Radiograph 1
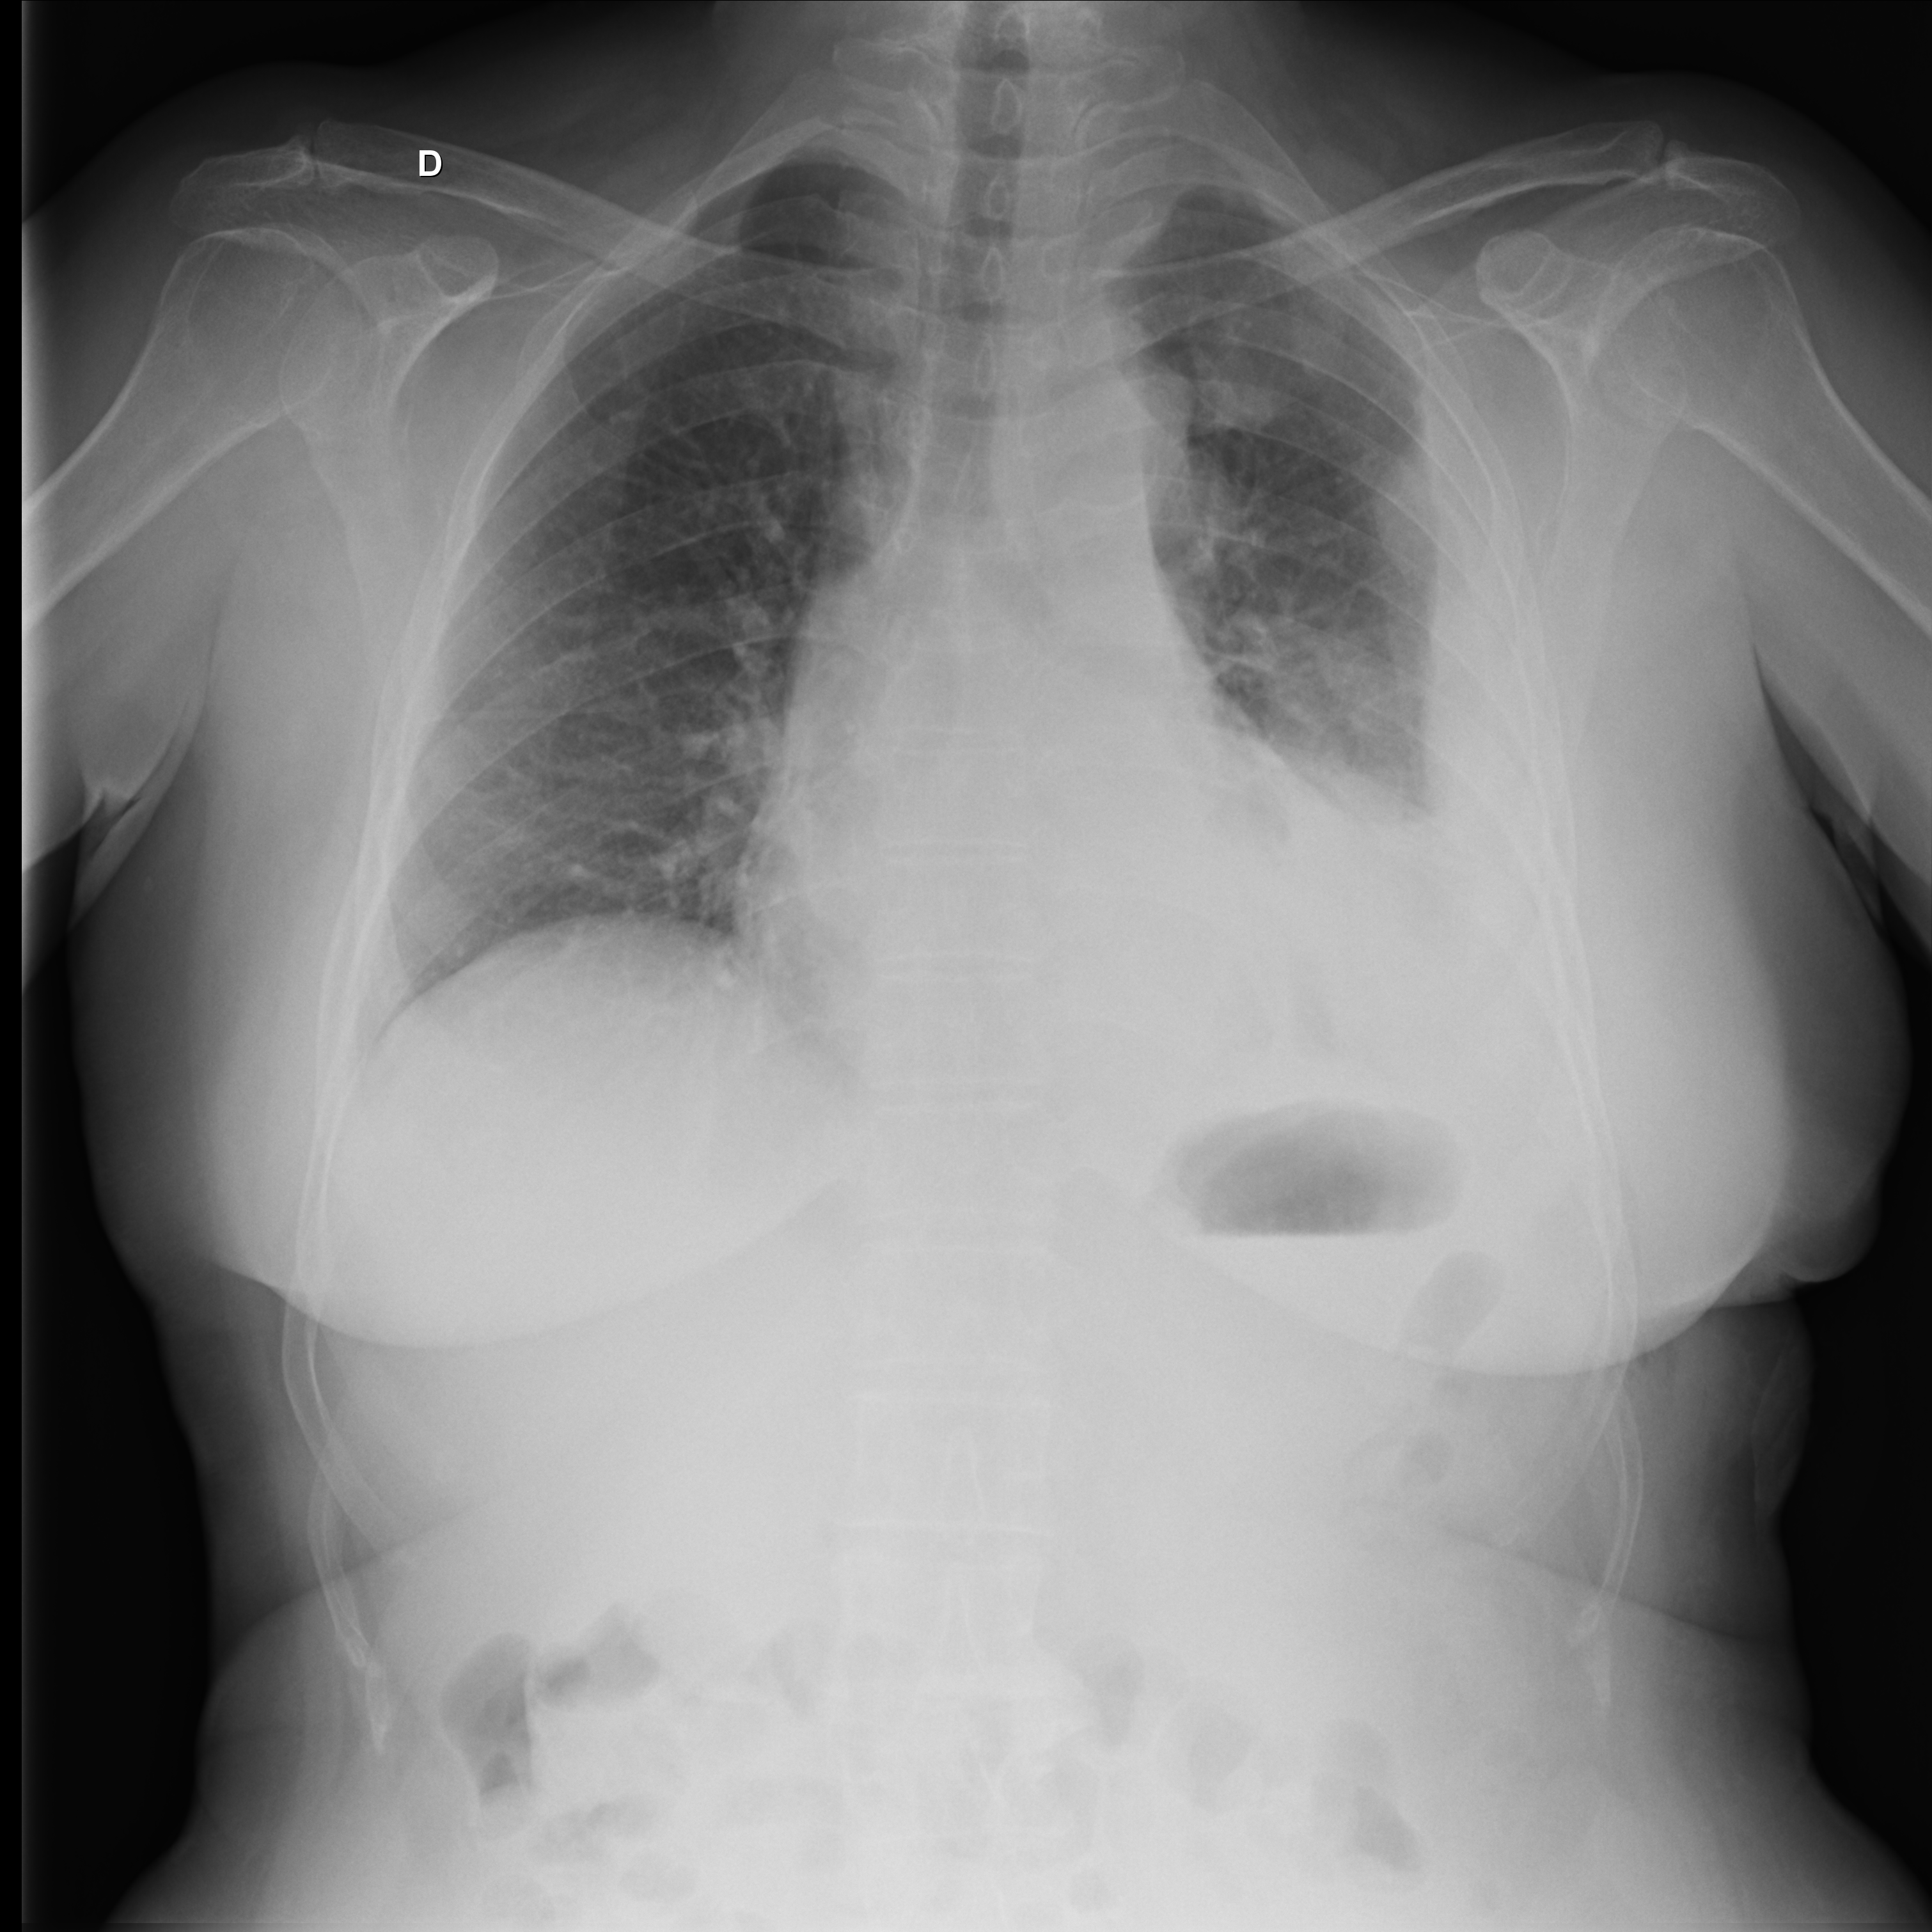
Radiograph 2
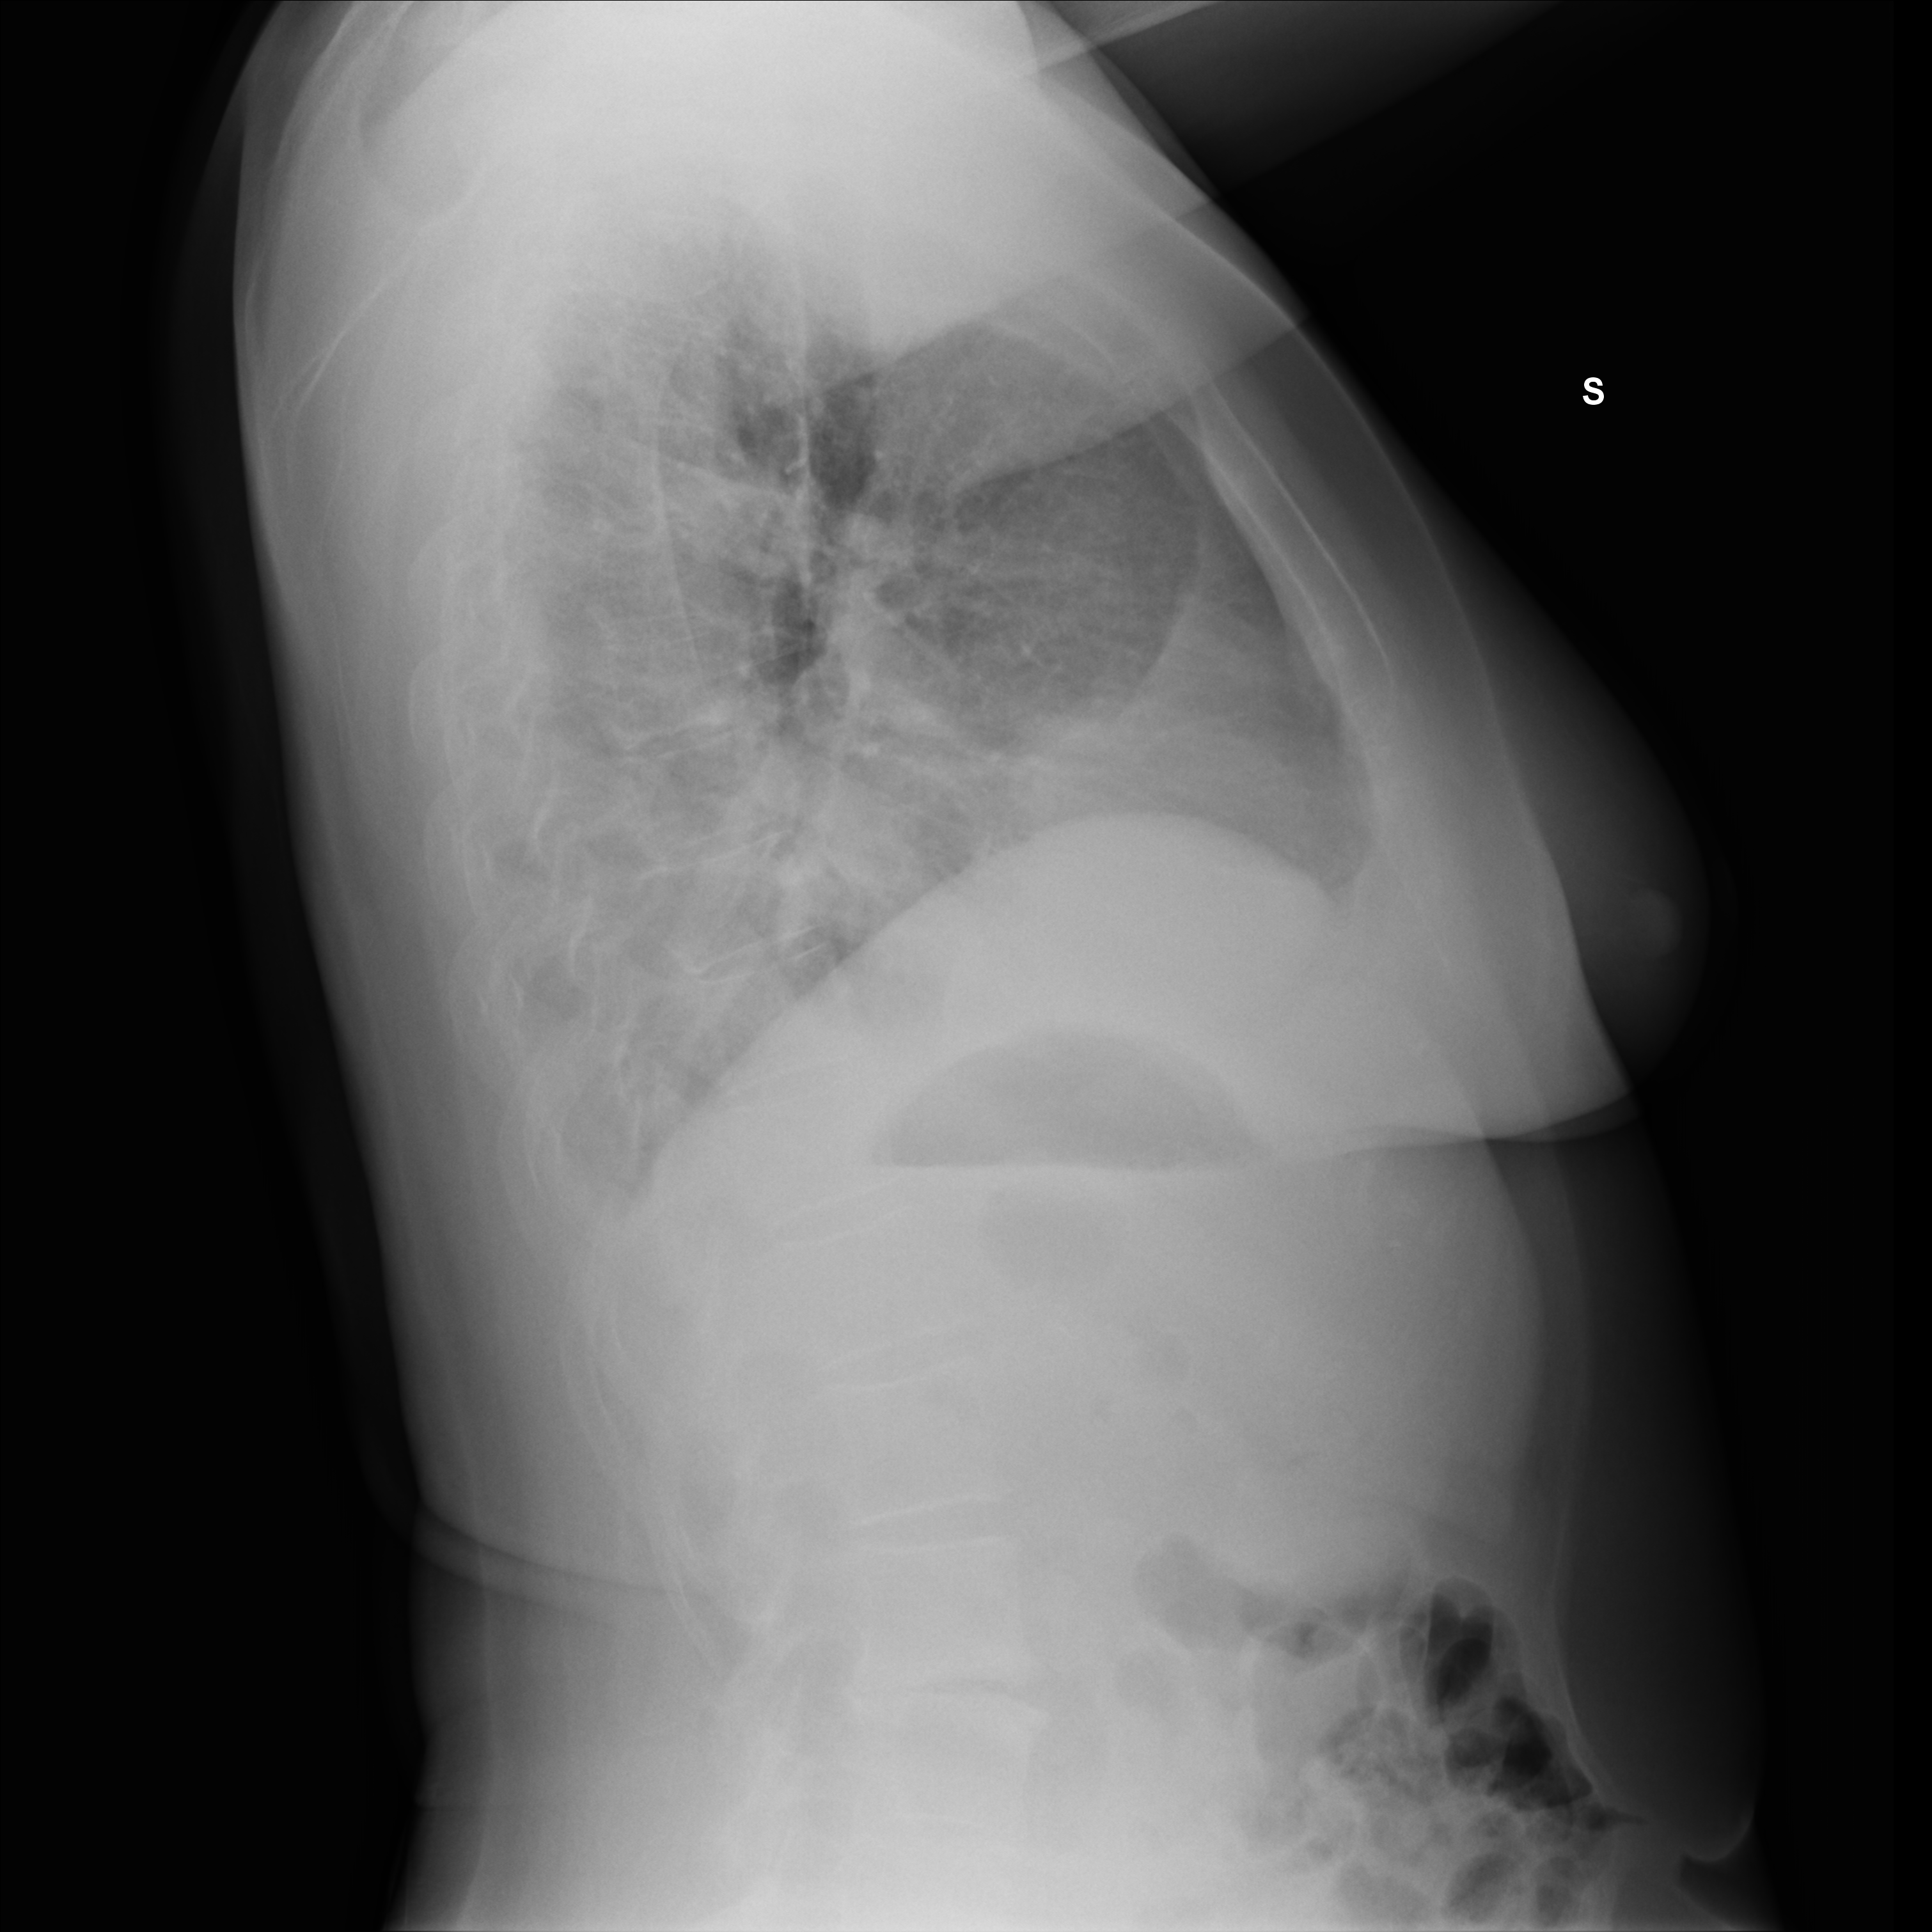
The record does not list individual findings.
Chest radiographs from one examination: PA (Radiograph 1), lateral (Radiograph 2).
A nasopharyngeal swab did not detect SARS-CoV-2 in this patient.
At least one radiological finding was recorded.